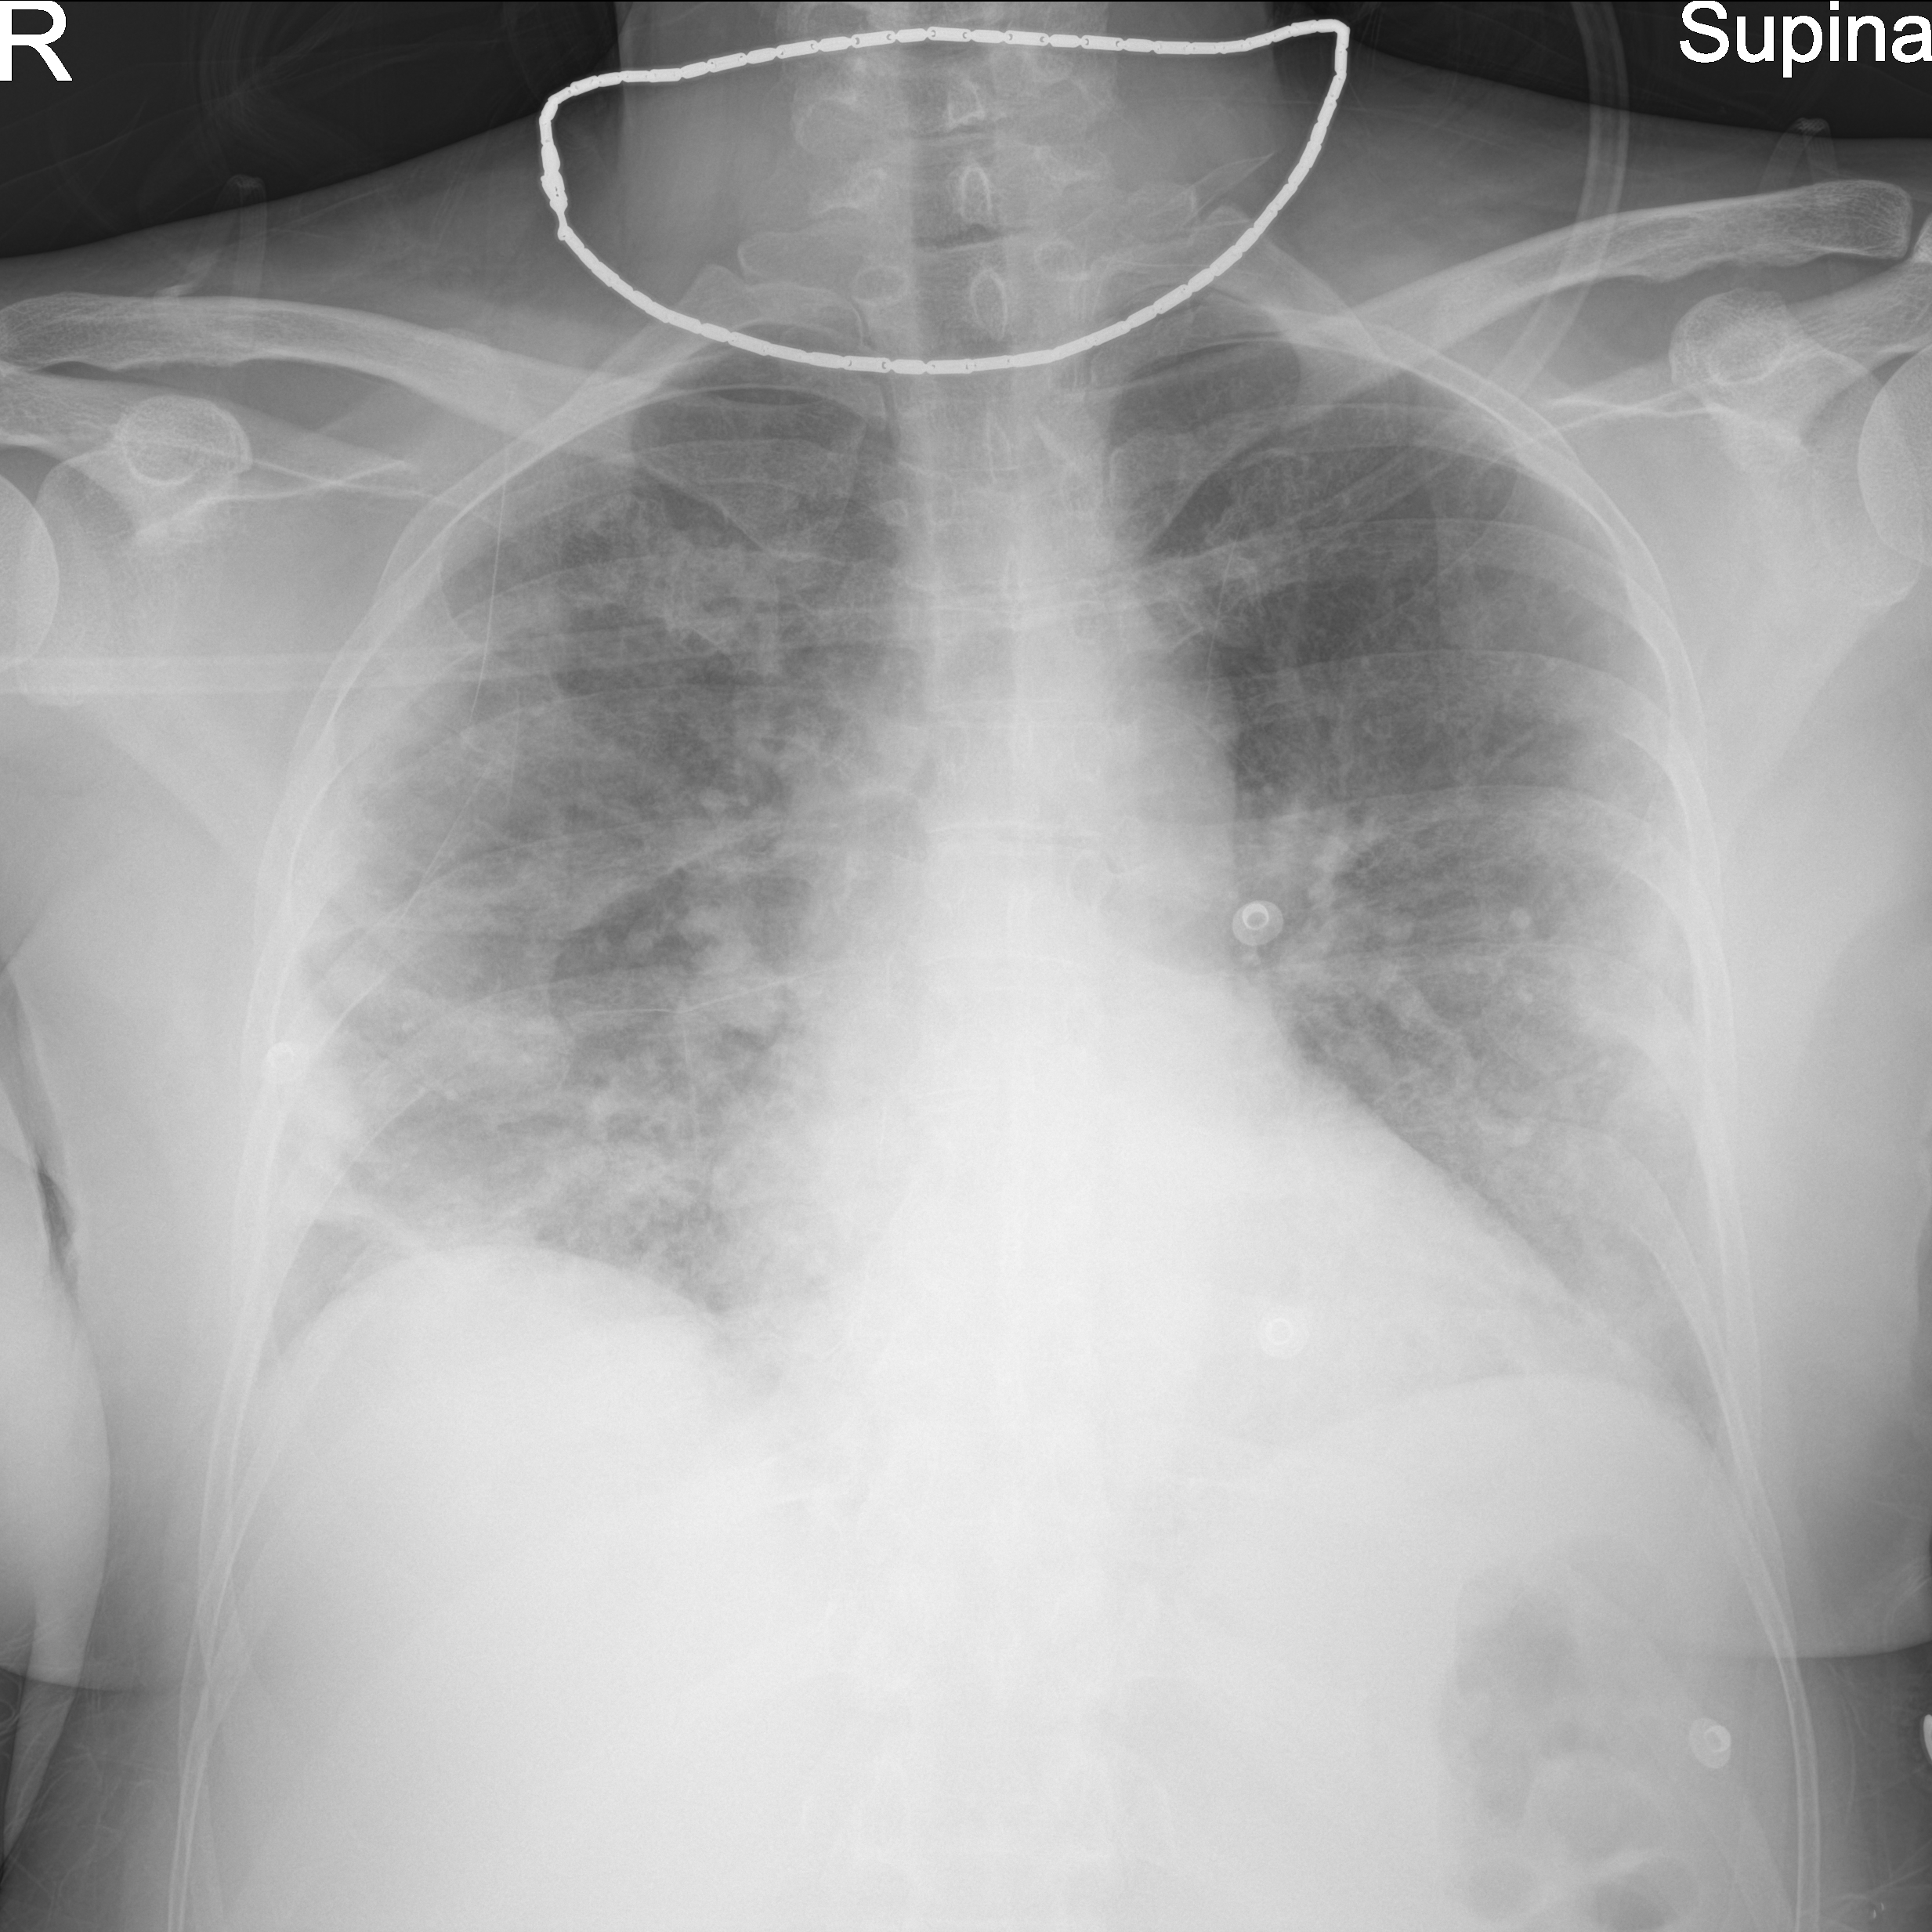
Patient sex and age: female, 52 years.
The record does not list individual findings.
Chest X-ray, anteroposterior (AP) projection.
A nasopharyngeal swab confirmed SARS-CoV-2 infection in this patient.